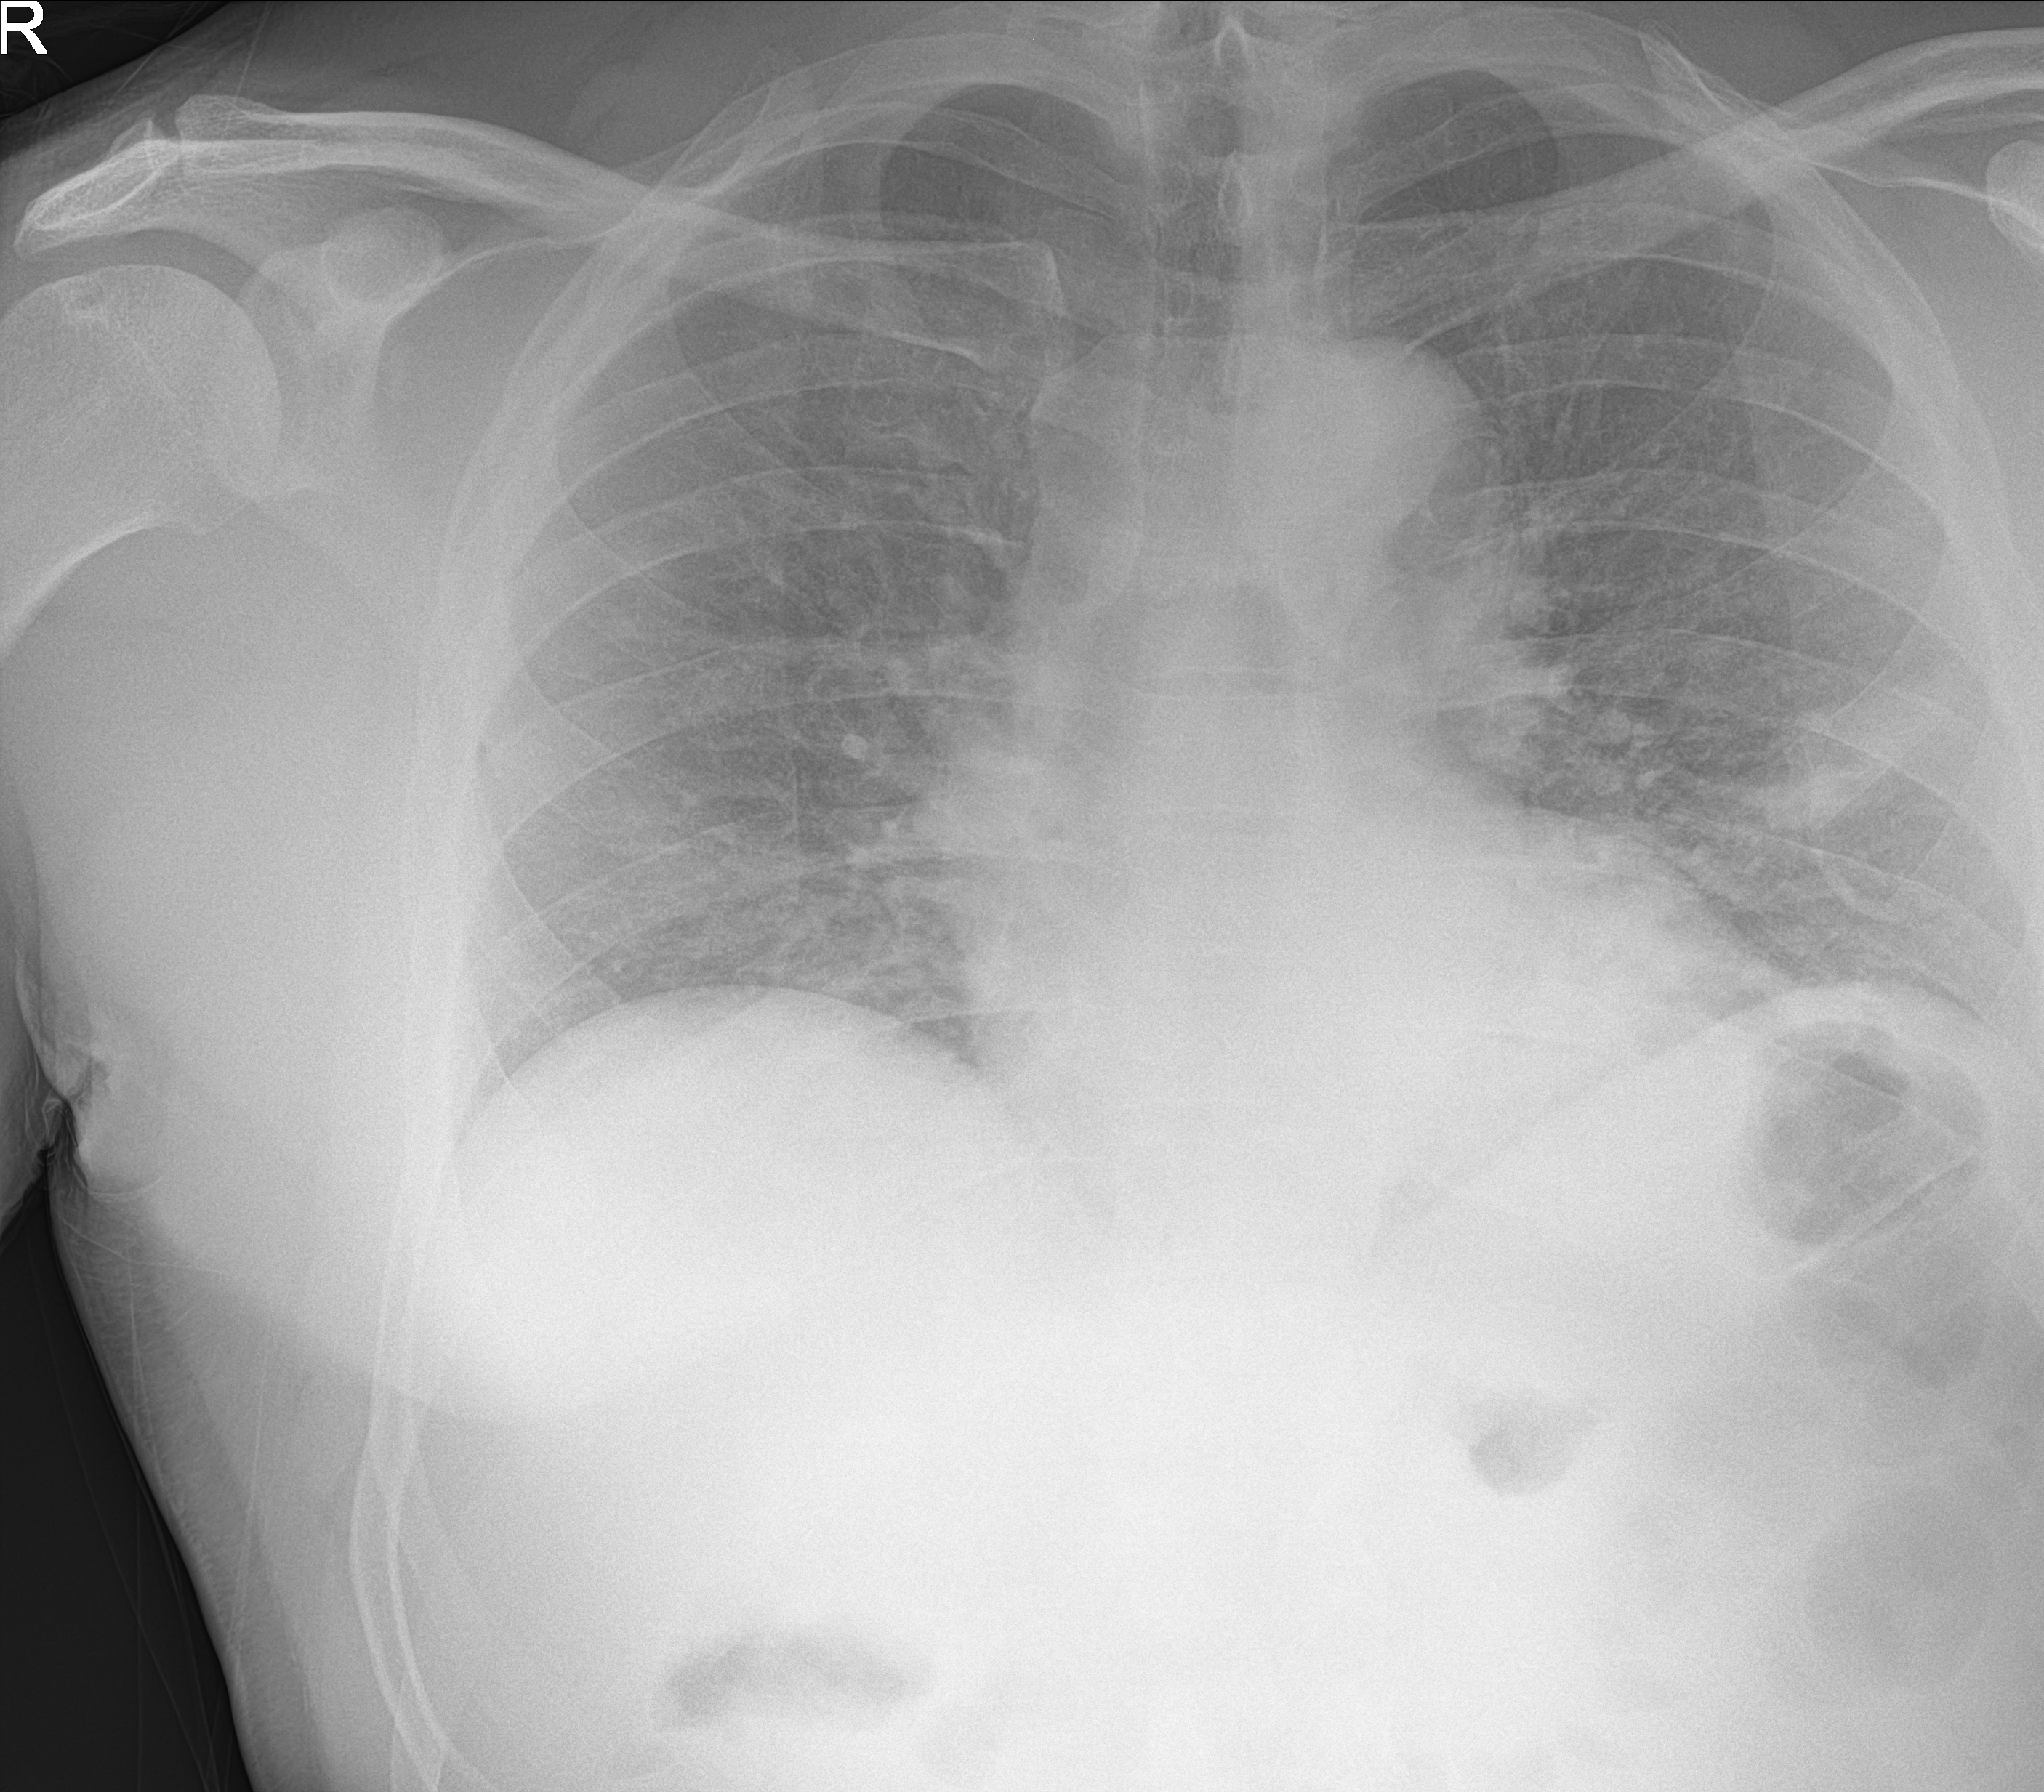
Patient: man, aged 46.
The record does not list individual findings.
Chest radiograph, AP (anteroposterior) view.
The nasopharyngeal swab was positive for SARS-CoV-2.